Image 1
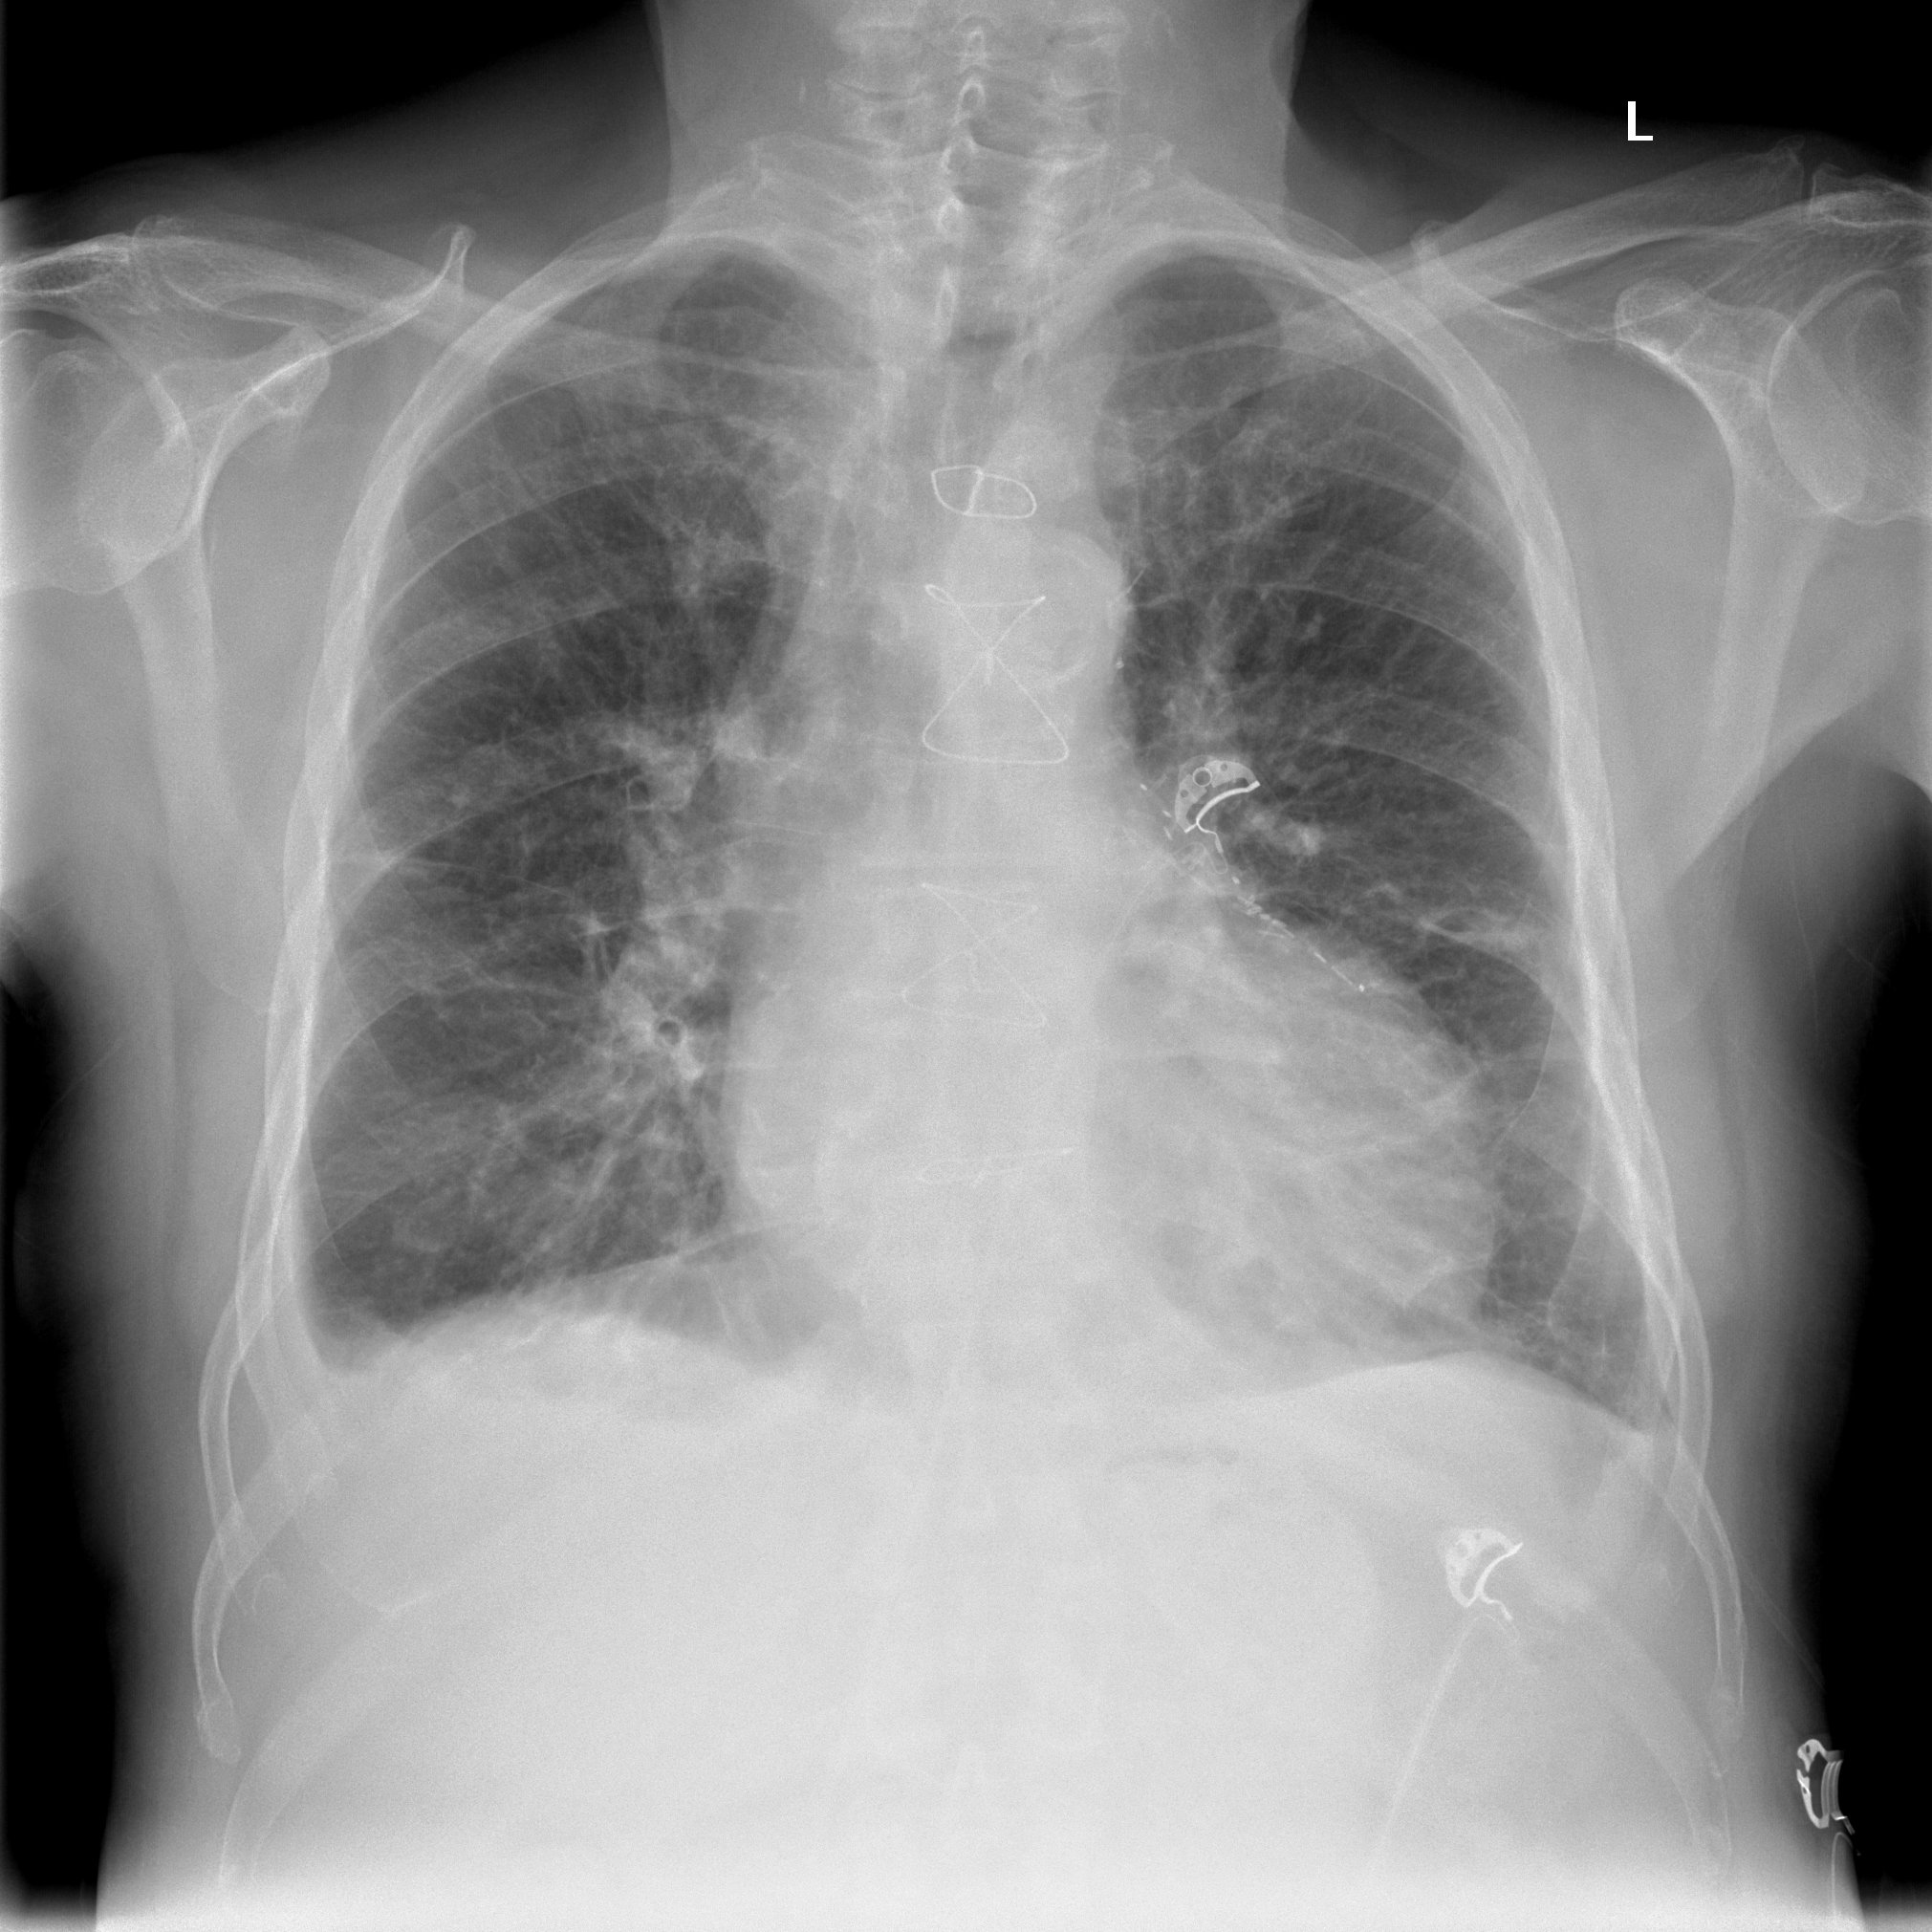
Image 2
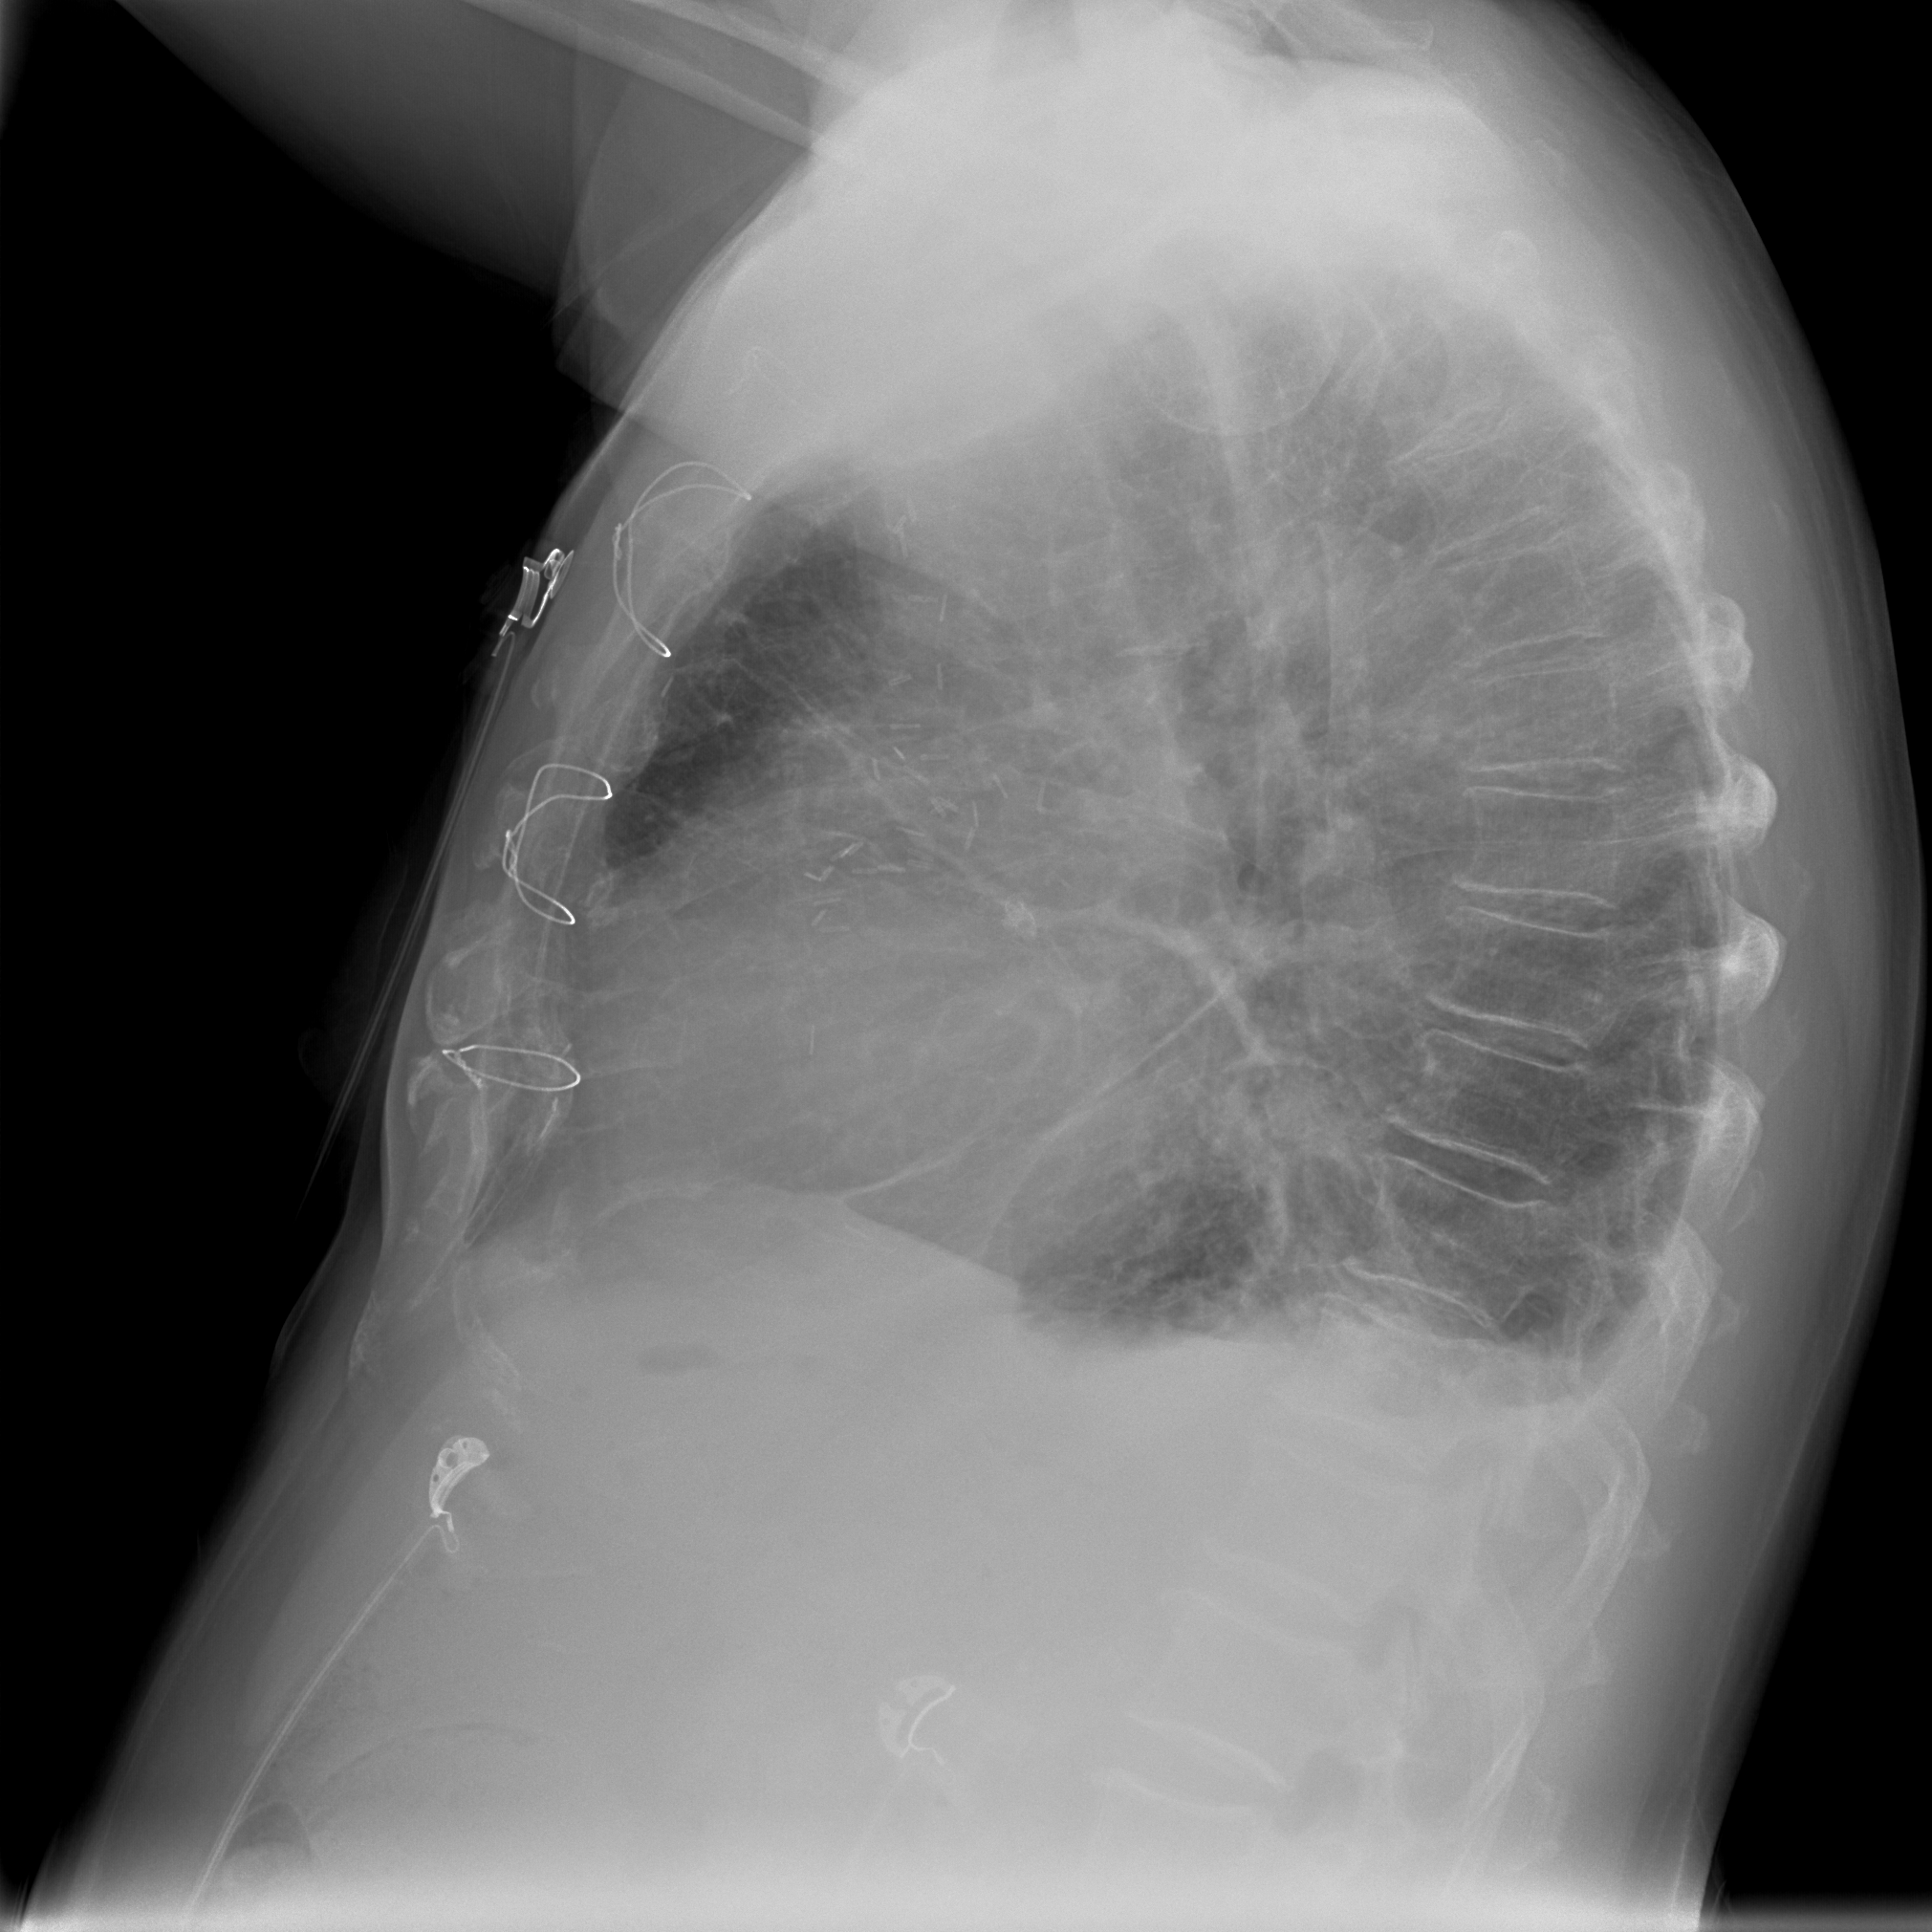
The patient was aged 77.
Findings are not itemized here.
Study: CXR
View: PA (Image 1), lateral (Image 2)
Patient sex: male
SARS-CoV-2 swab result: positive (virus detected)
Finding label: radiological finding recorded